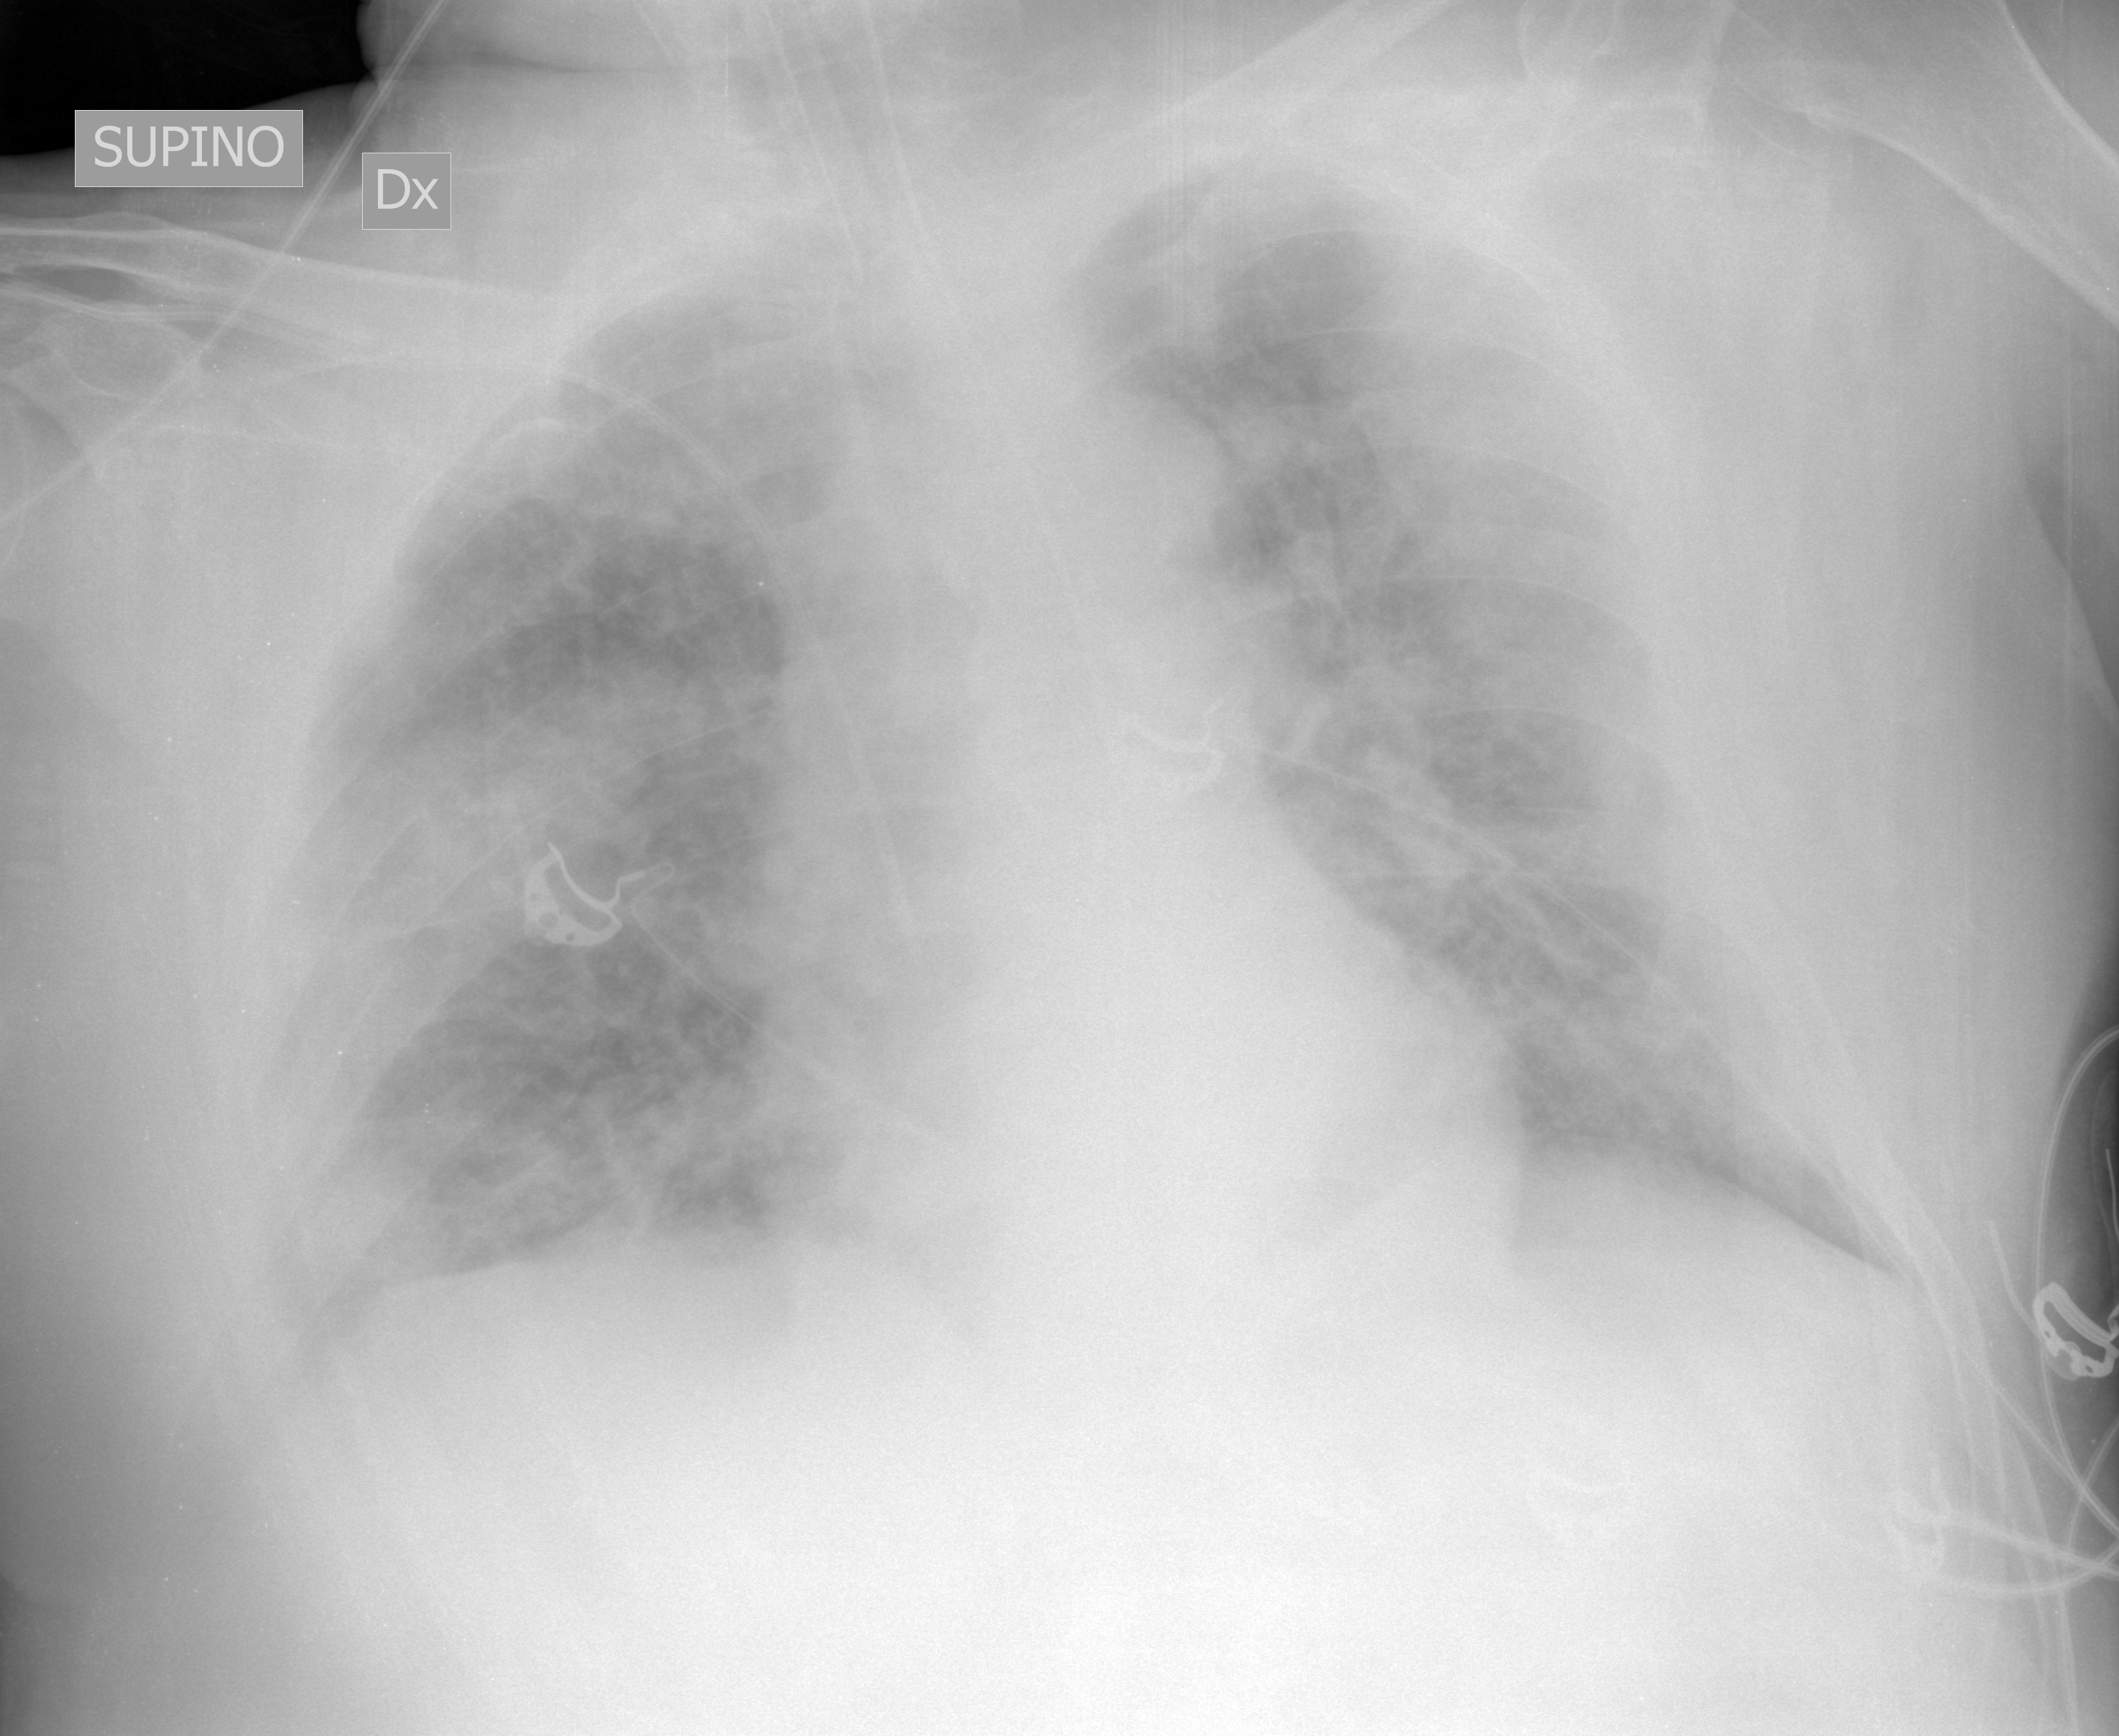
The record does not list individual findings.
This is a chest radiograph in the AP projection.
SARS-CoV-2 swab:
Positive (virus detected).